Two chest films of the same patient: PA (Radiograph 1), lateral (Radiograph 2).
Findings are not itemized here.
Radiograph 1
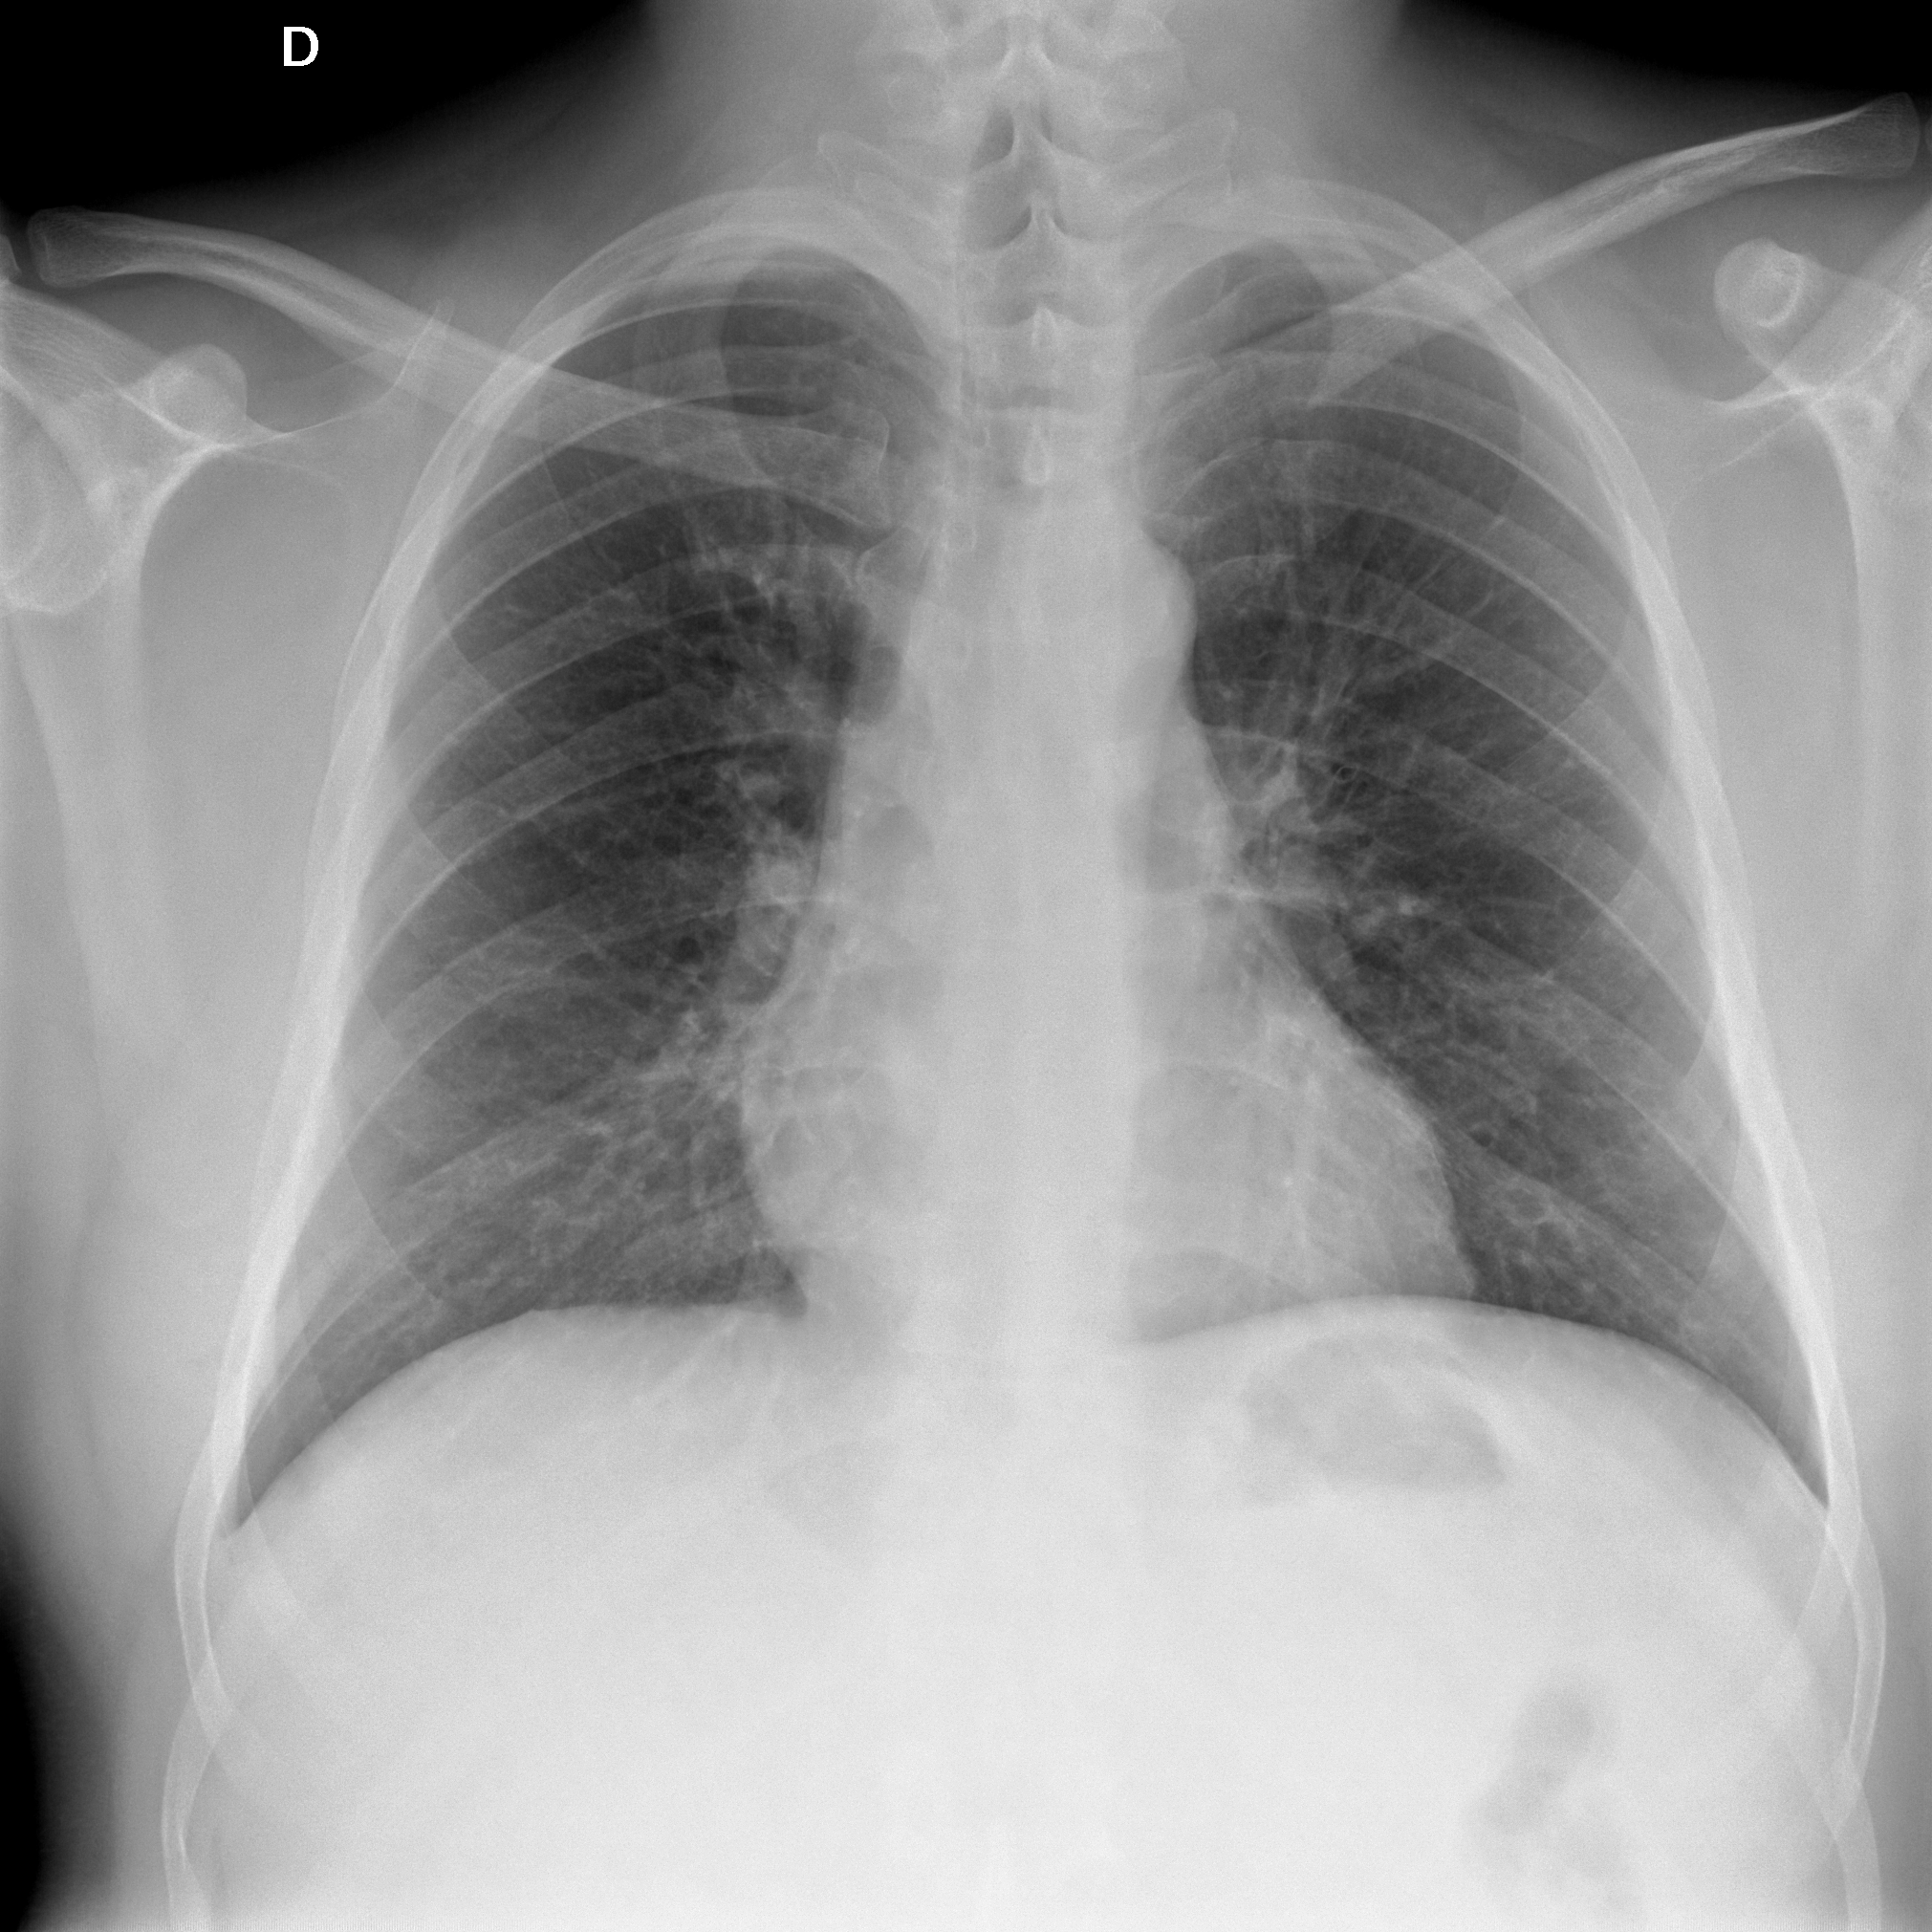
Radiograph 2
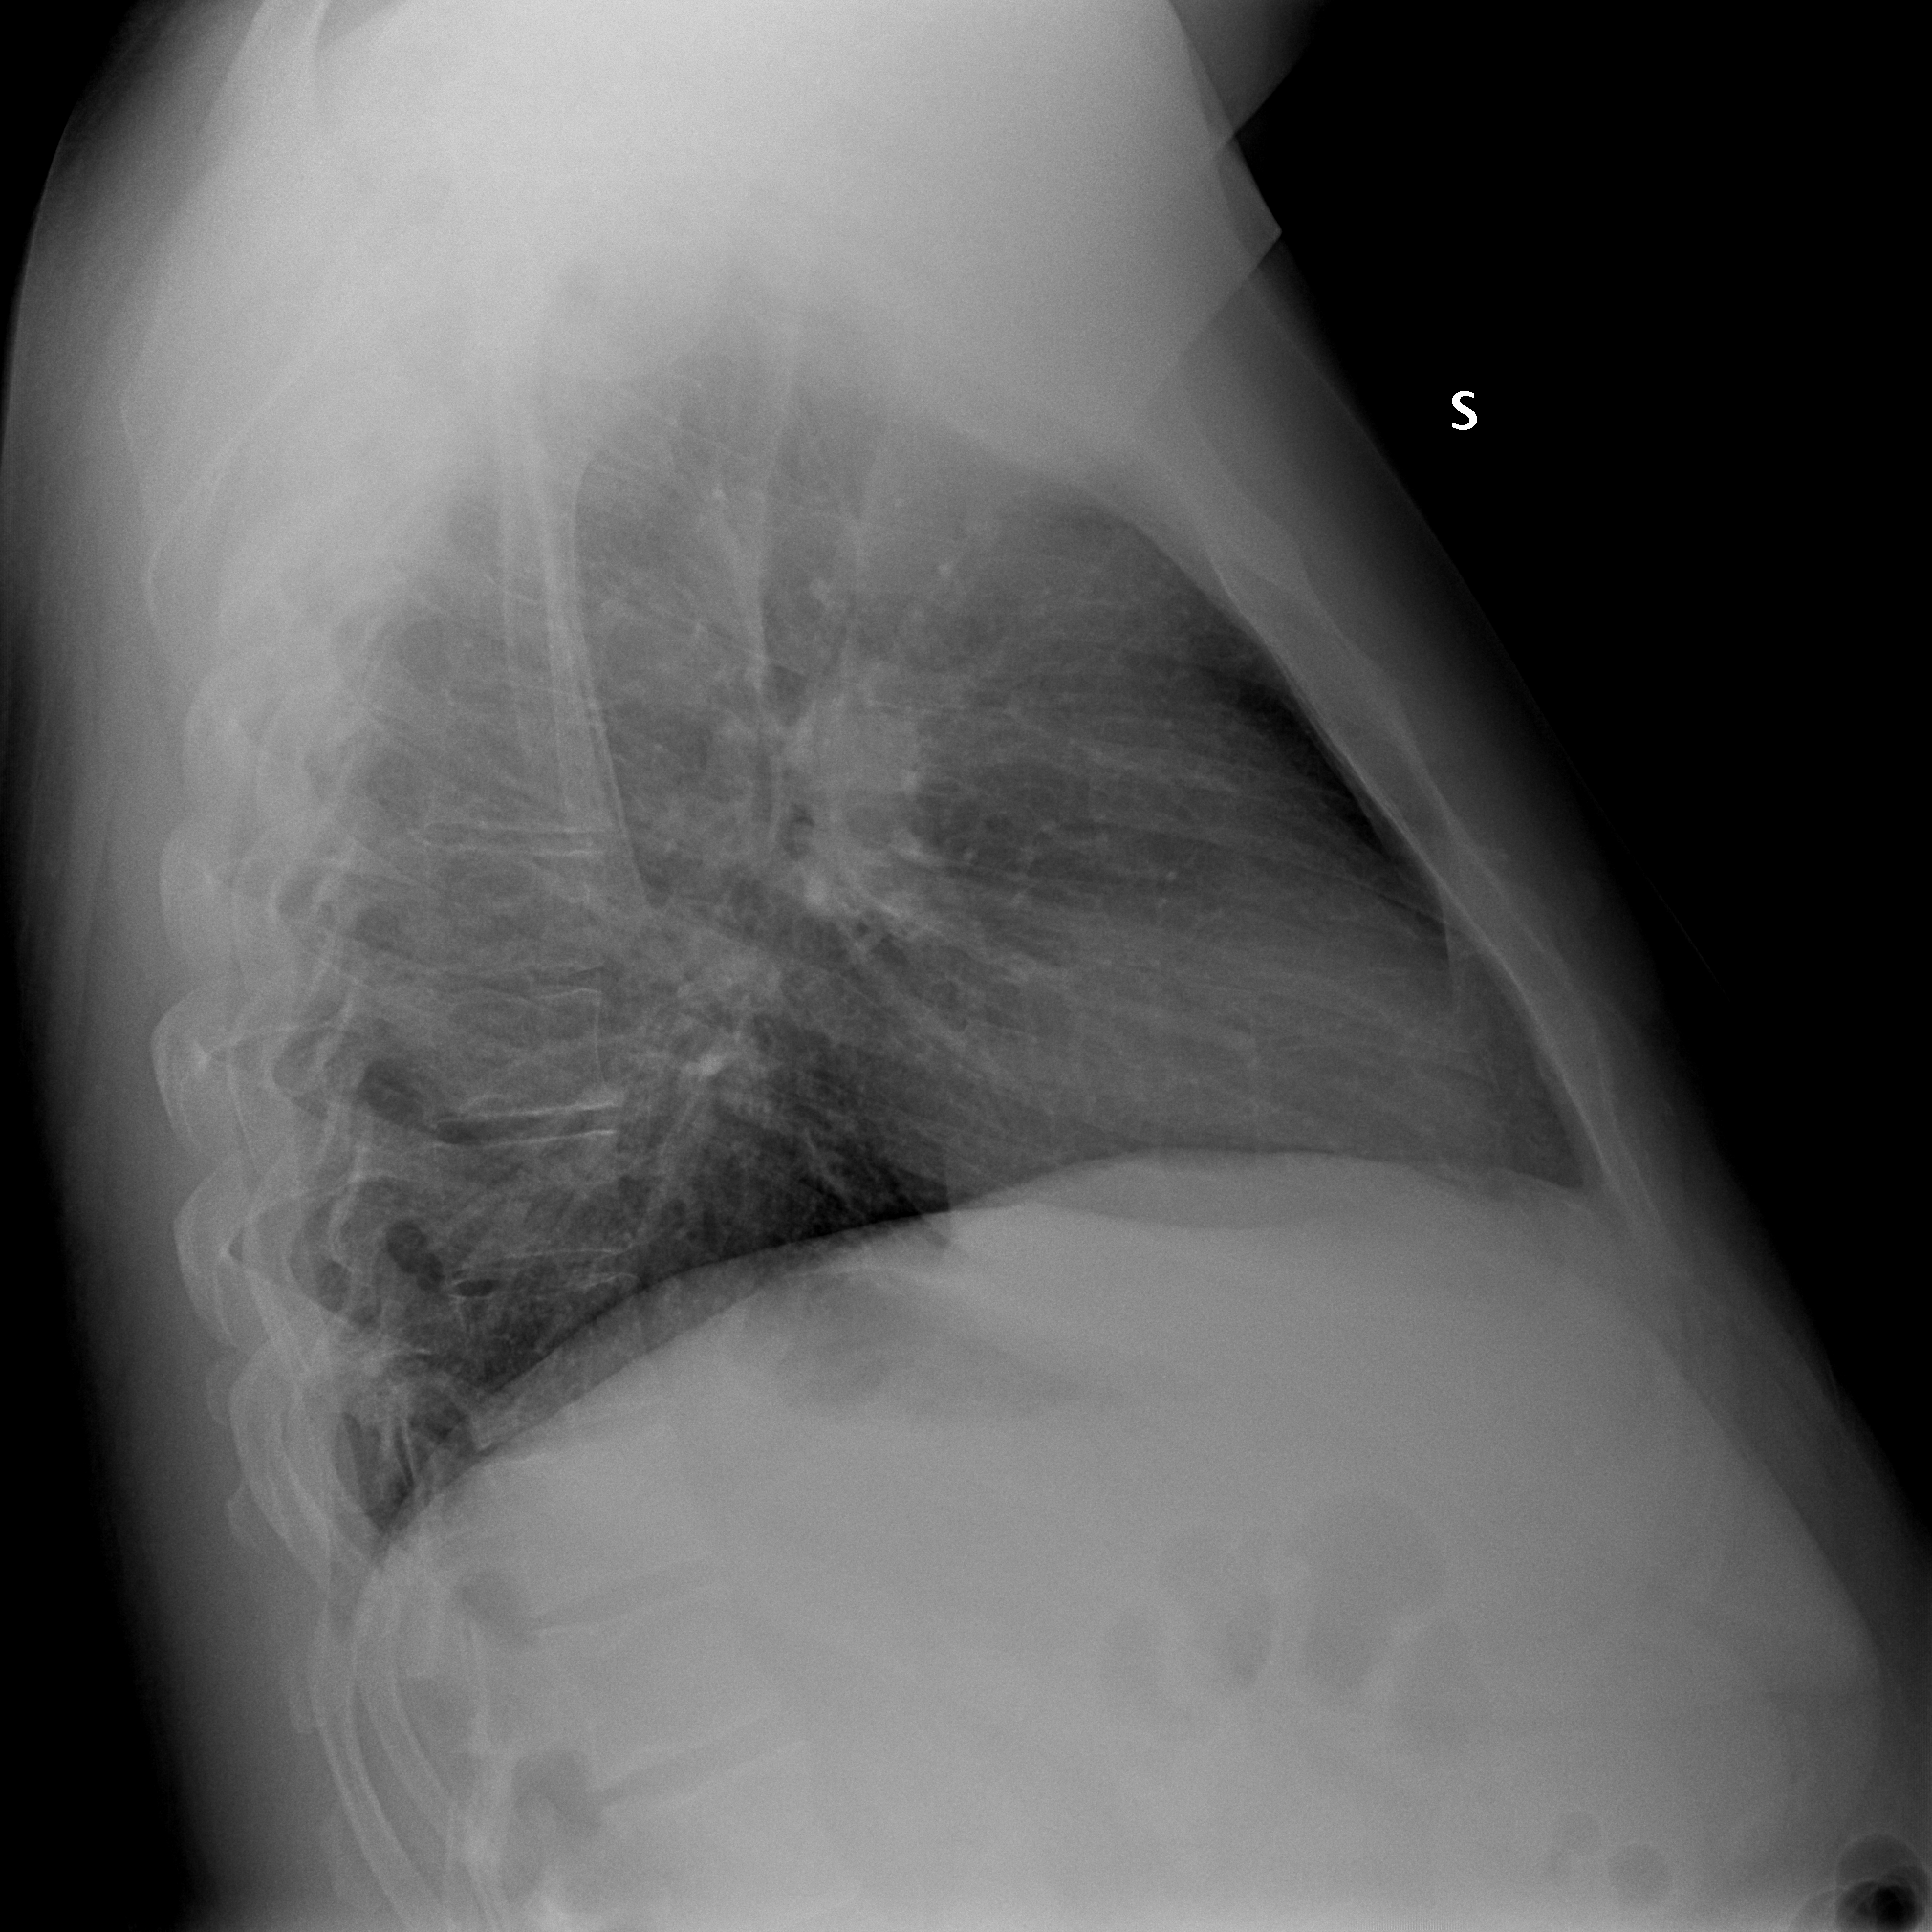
Laboratory testing of a nasopharyngeal swab was negative for SARS-CoV-2.
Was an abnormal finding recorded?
No. No apparent lung pathology was recorded.